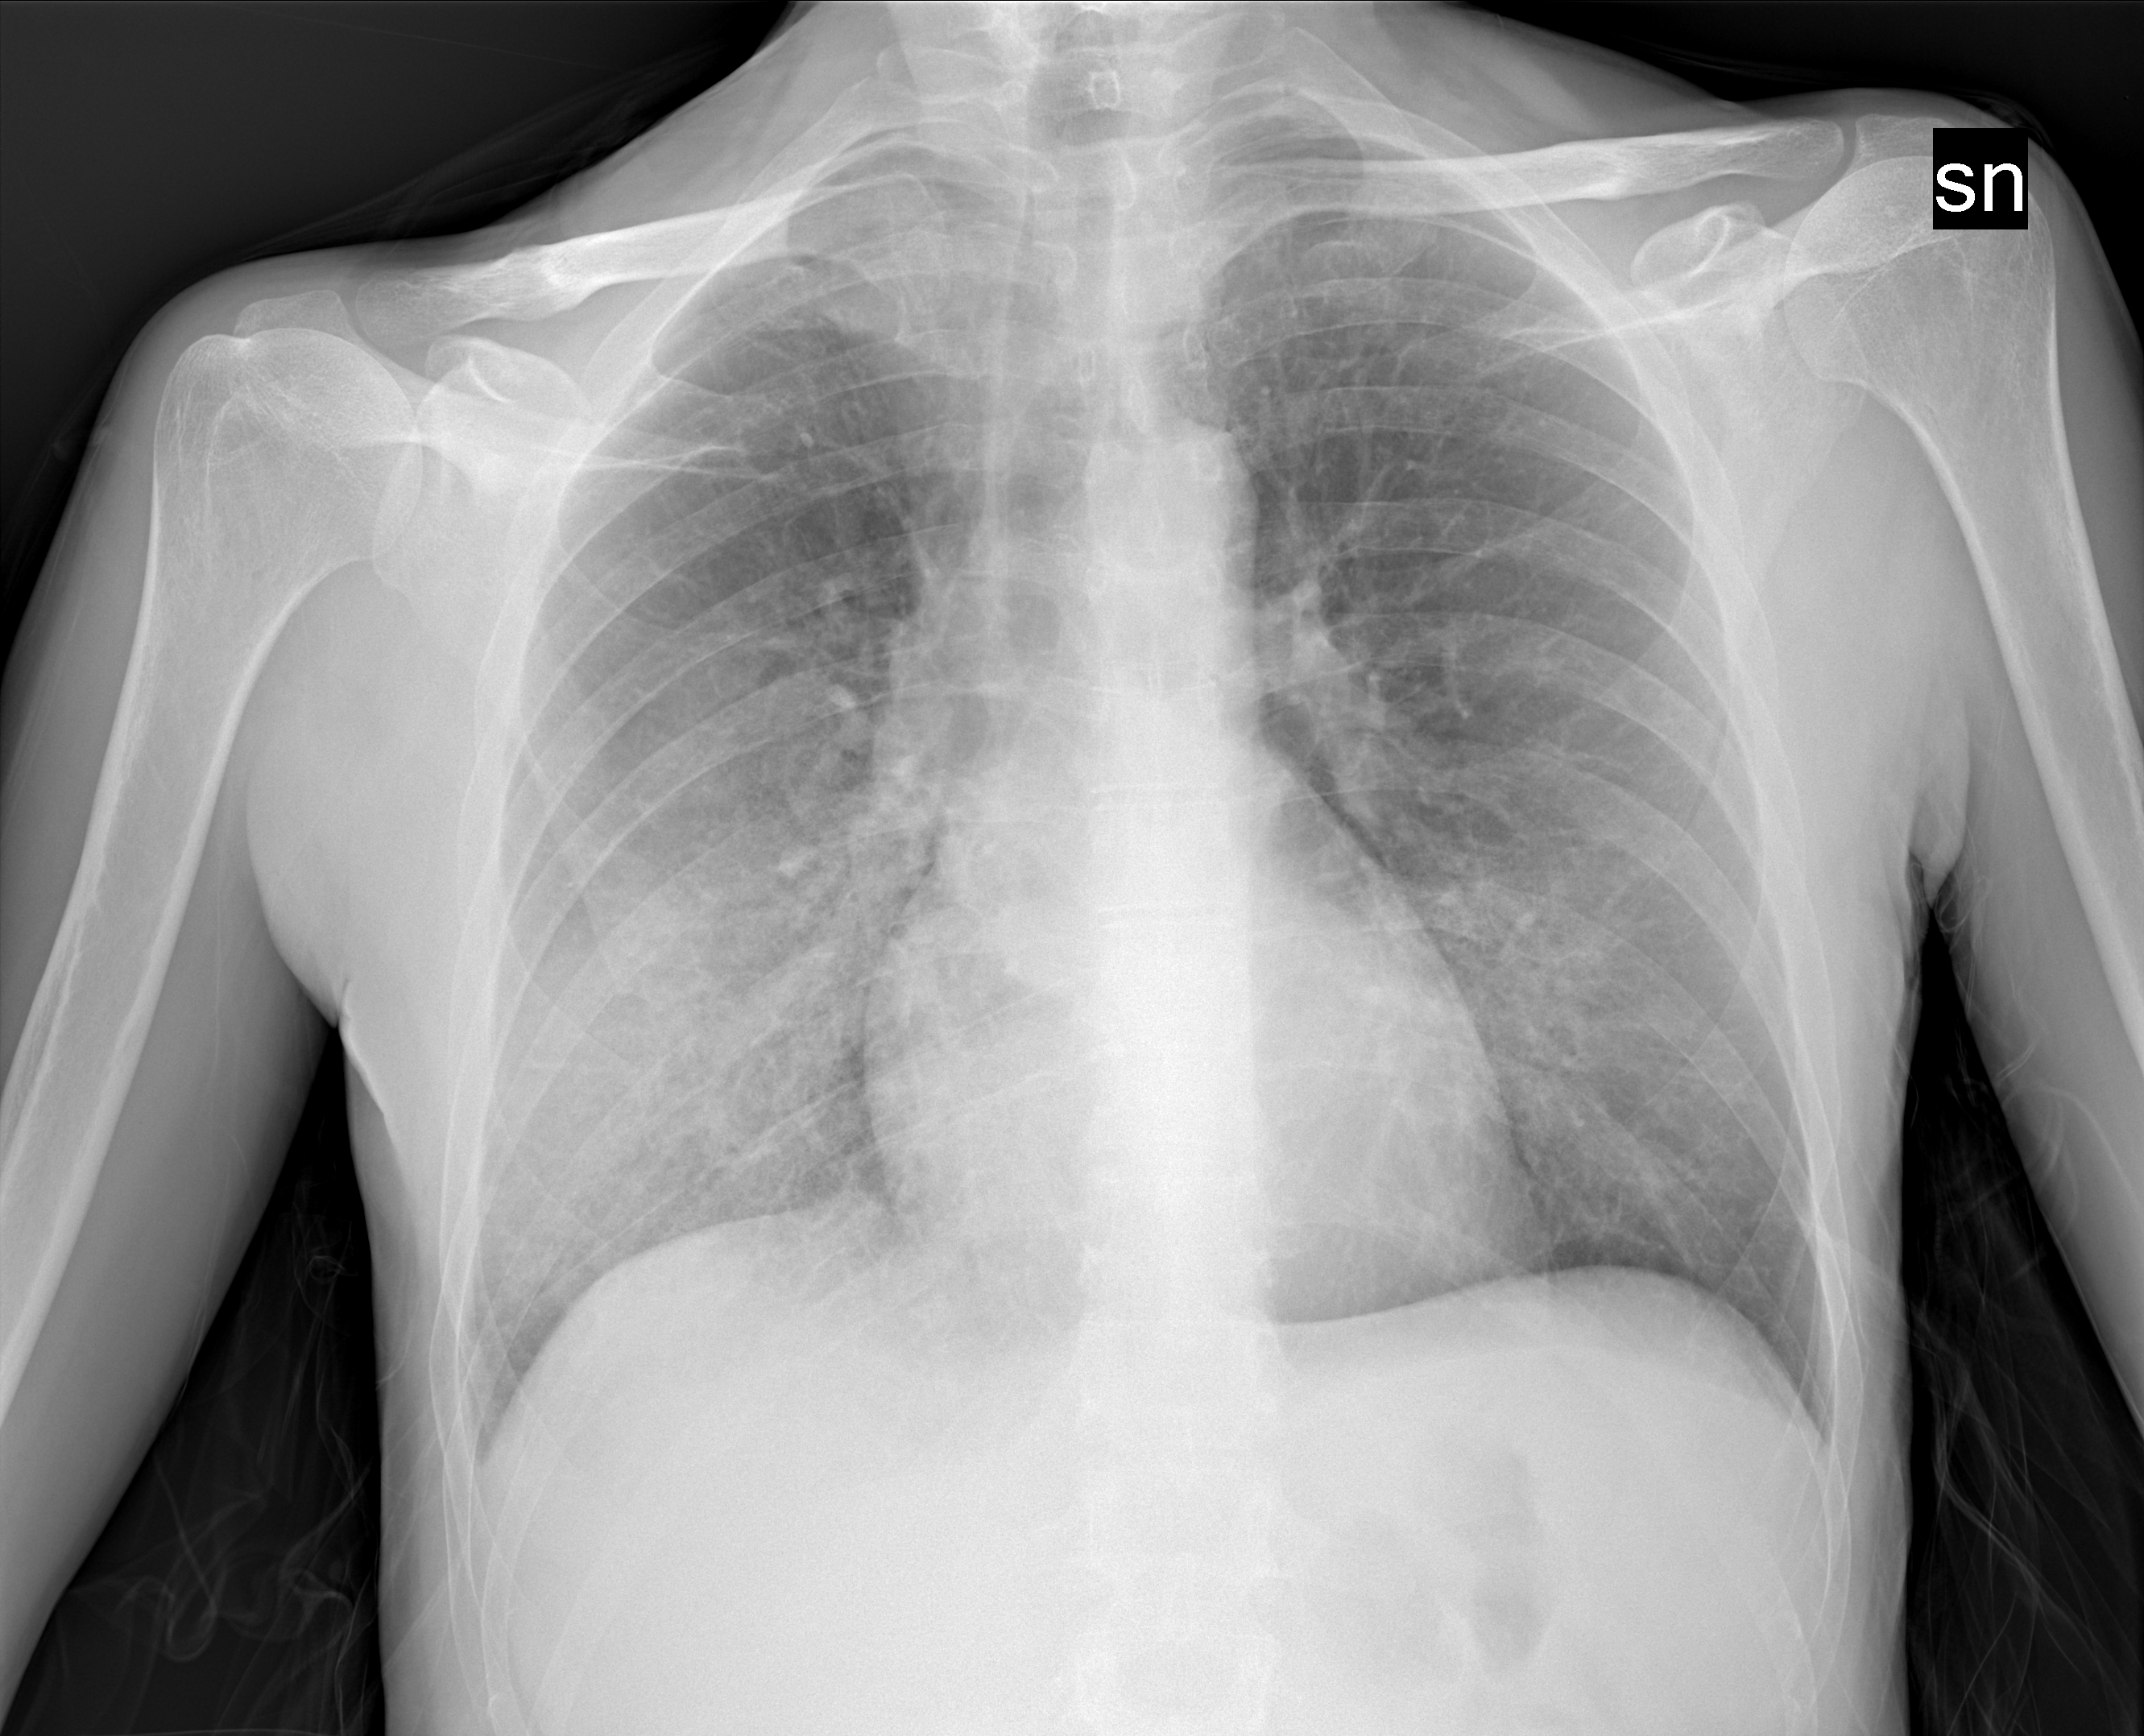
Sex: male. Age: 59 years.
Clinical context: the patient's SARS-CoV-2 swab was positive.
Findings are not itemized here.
CXR, anteroposterior (AP).
Radiologists recorded an abnormal finding.